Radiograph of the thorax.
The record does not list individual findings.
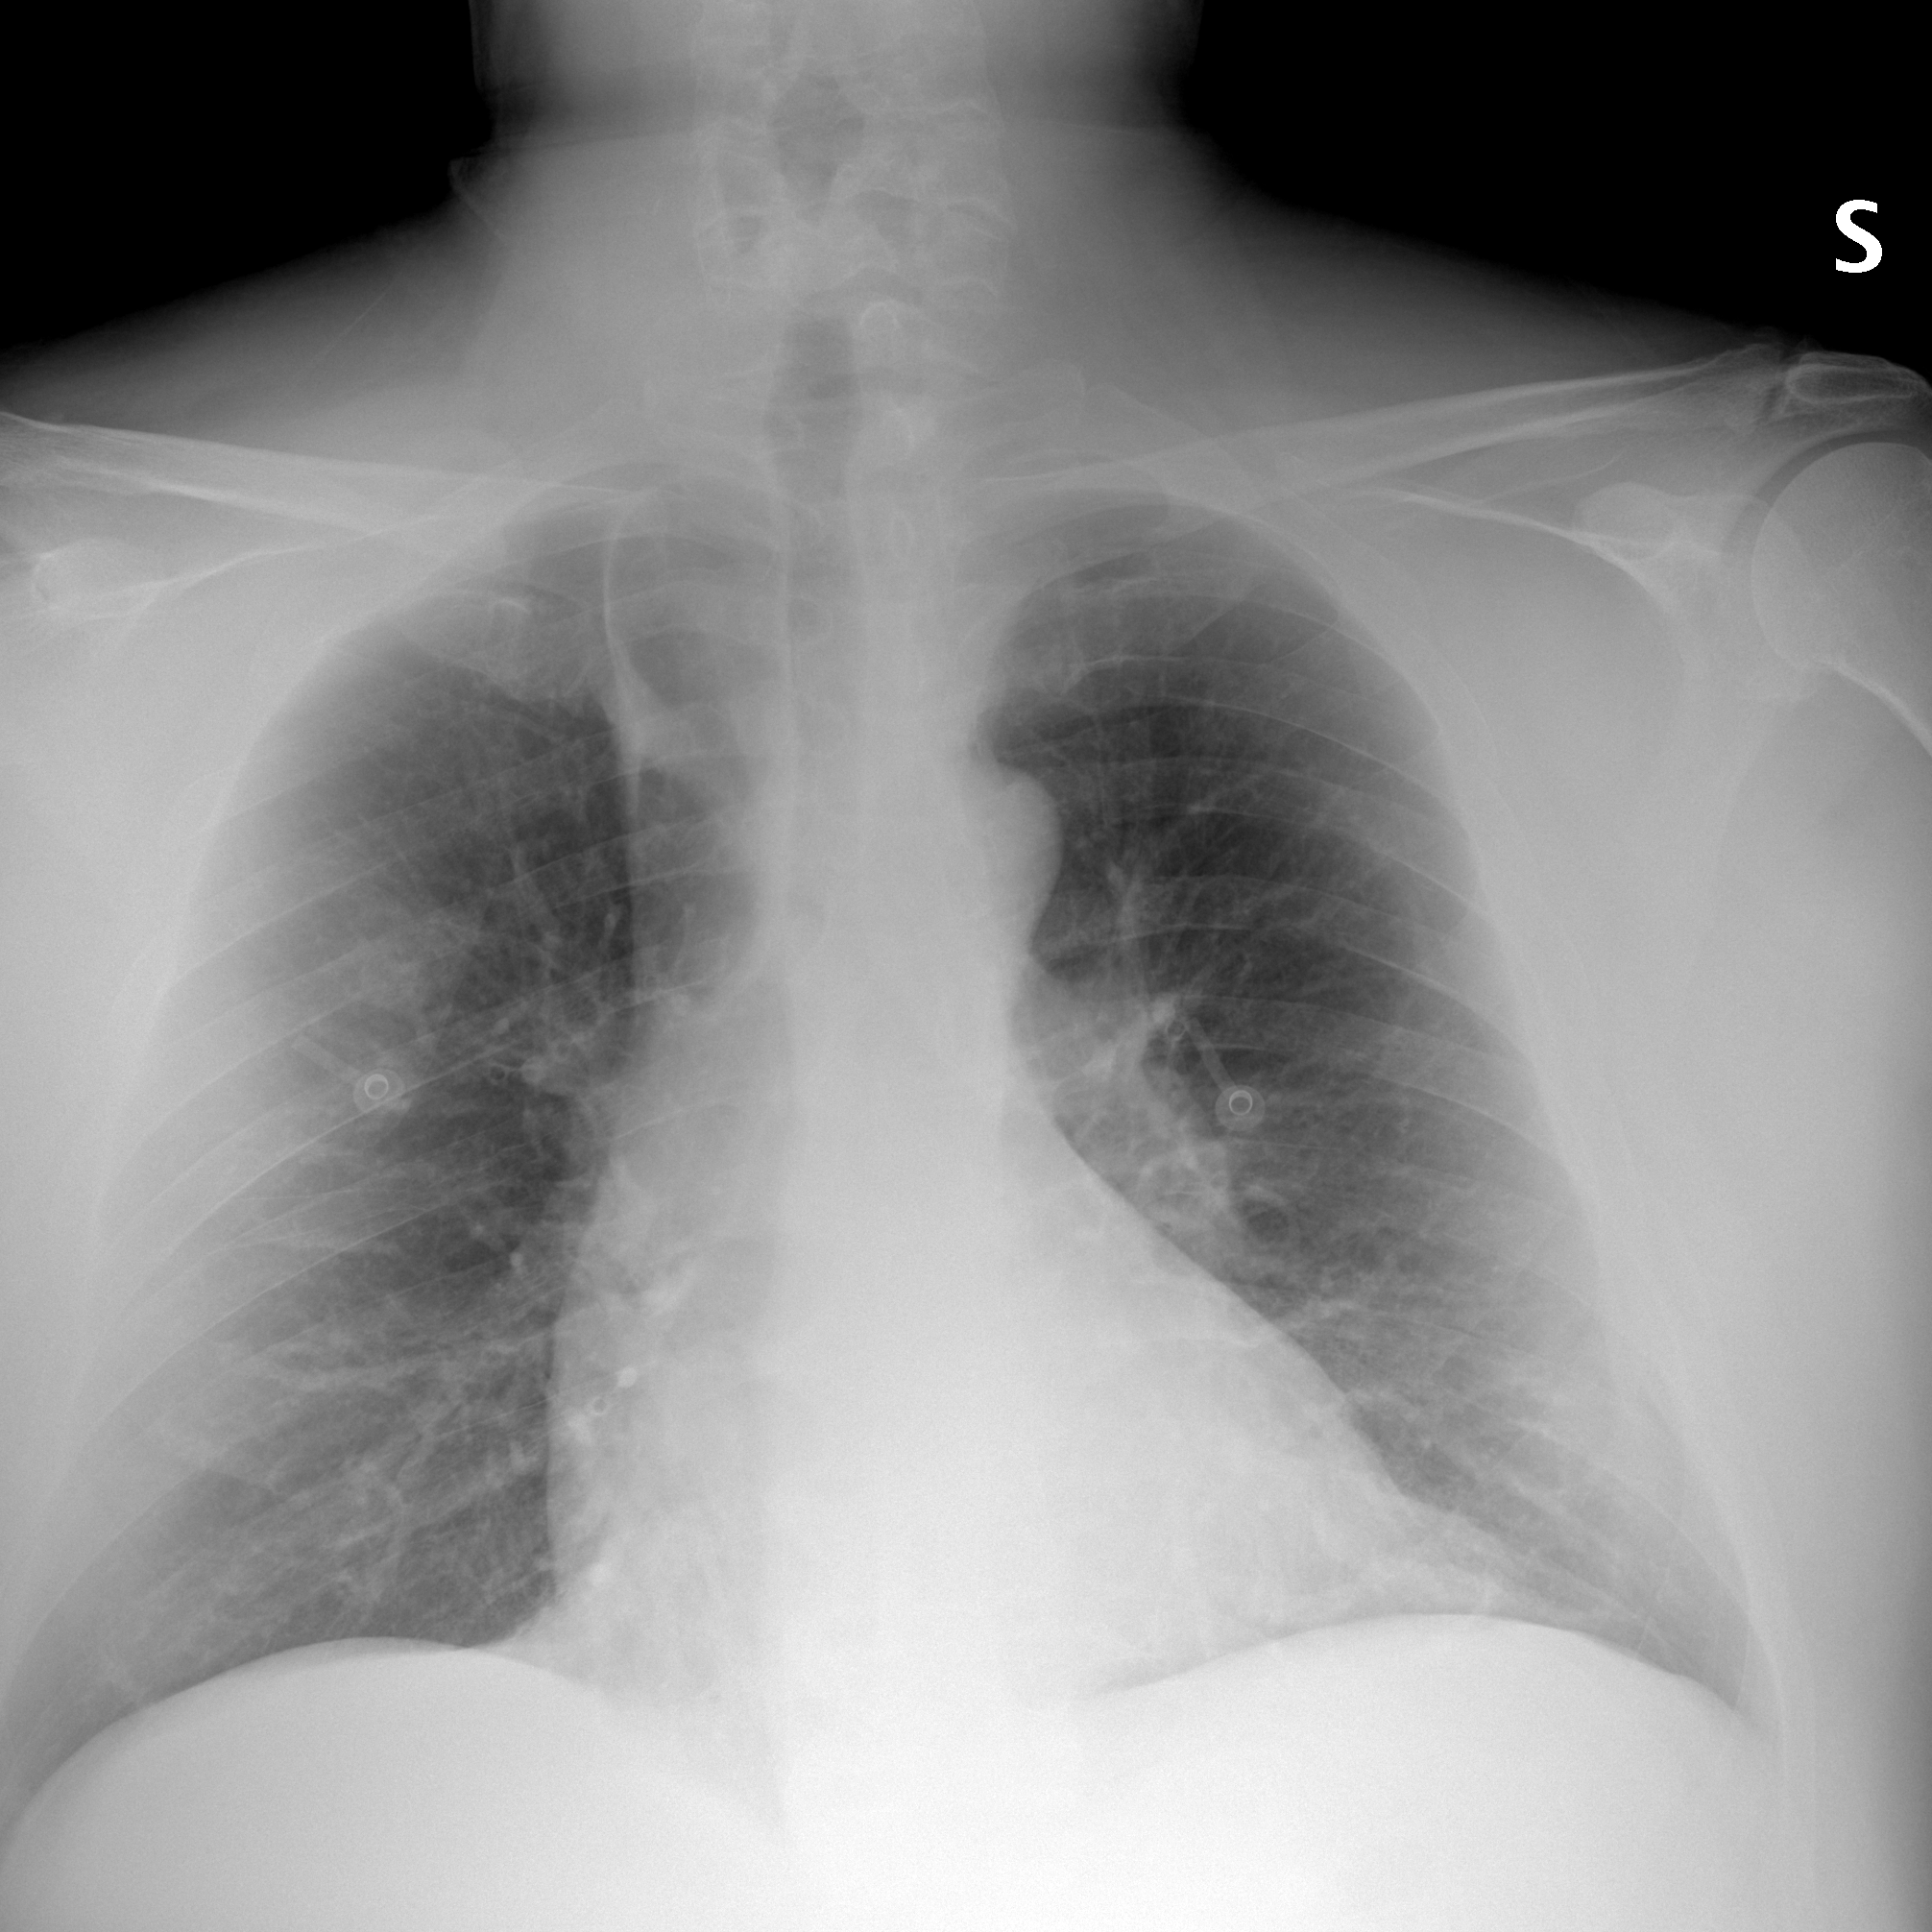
Laboratory testing of a nasopharyngeal swab was positive for SARS-CoV-2.